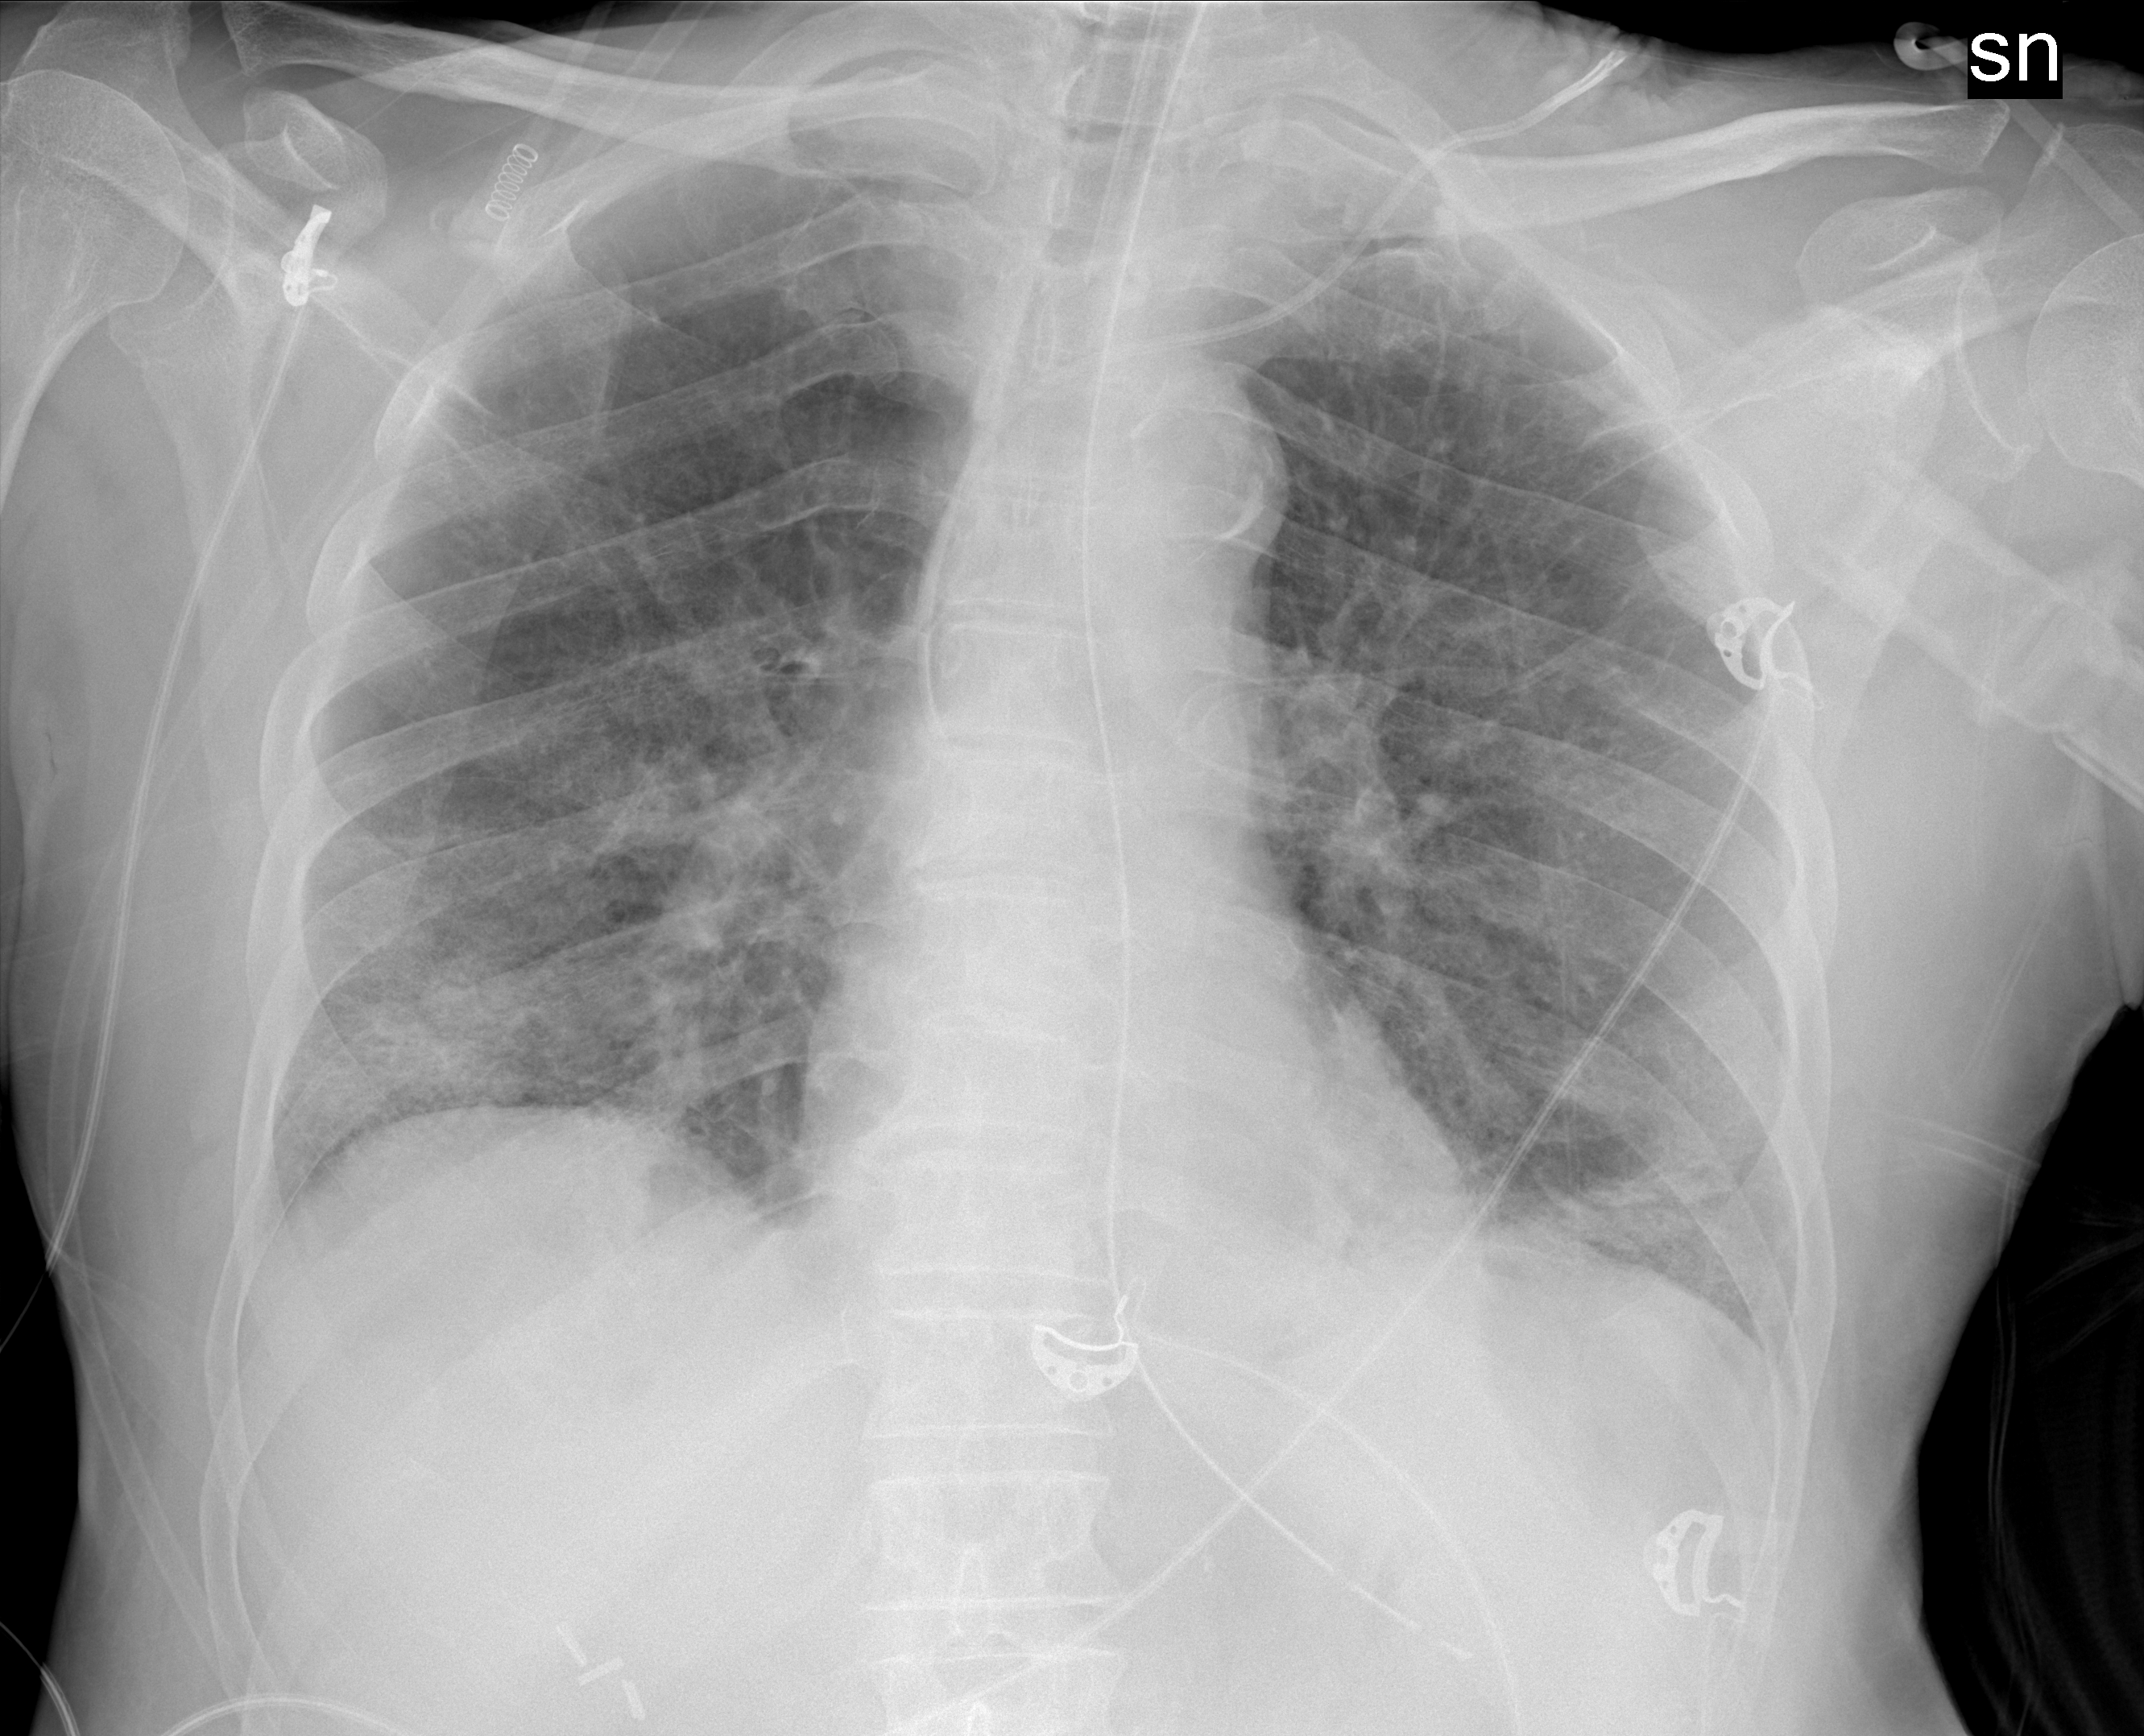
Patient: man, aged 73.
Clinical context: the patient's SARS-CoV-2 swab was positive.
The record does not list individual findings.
Examination: chest radiograph, single AP (anteroposterior) view.
Radiologists recorded an abnormal finding.